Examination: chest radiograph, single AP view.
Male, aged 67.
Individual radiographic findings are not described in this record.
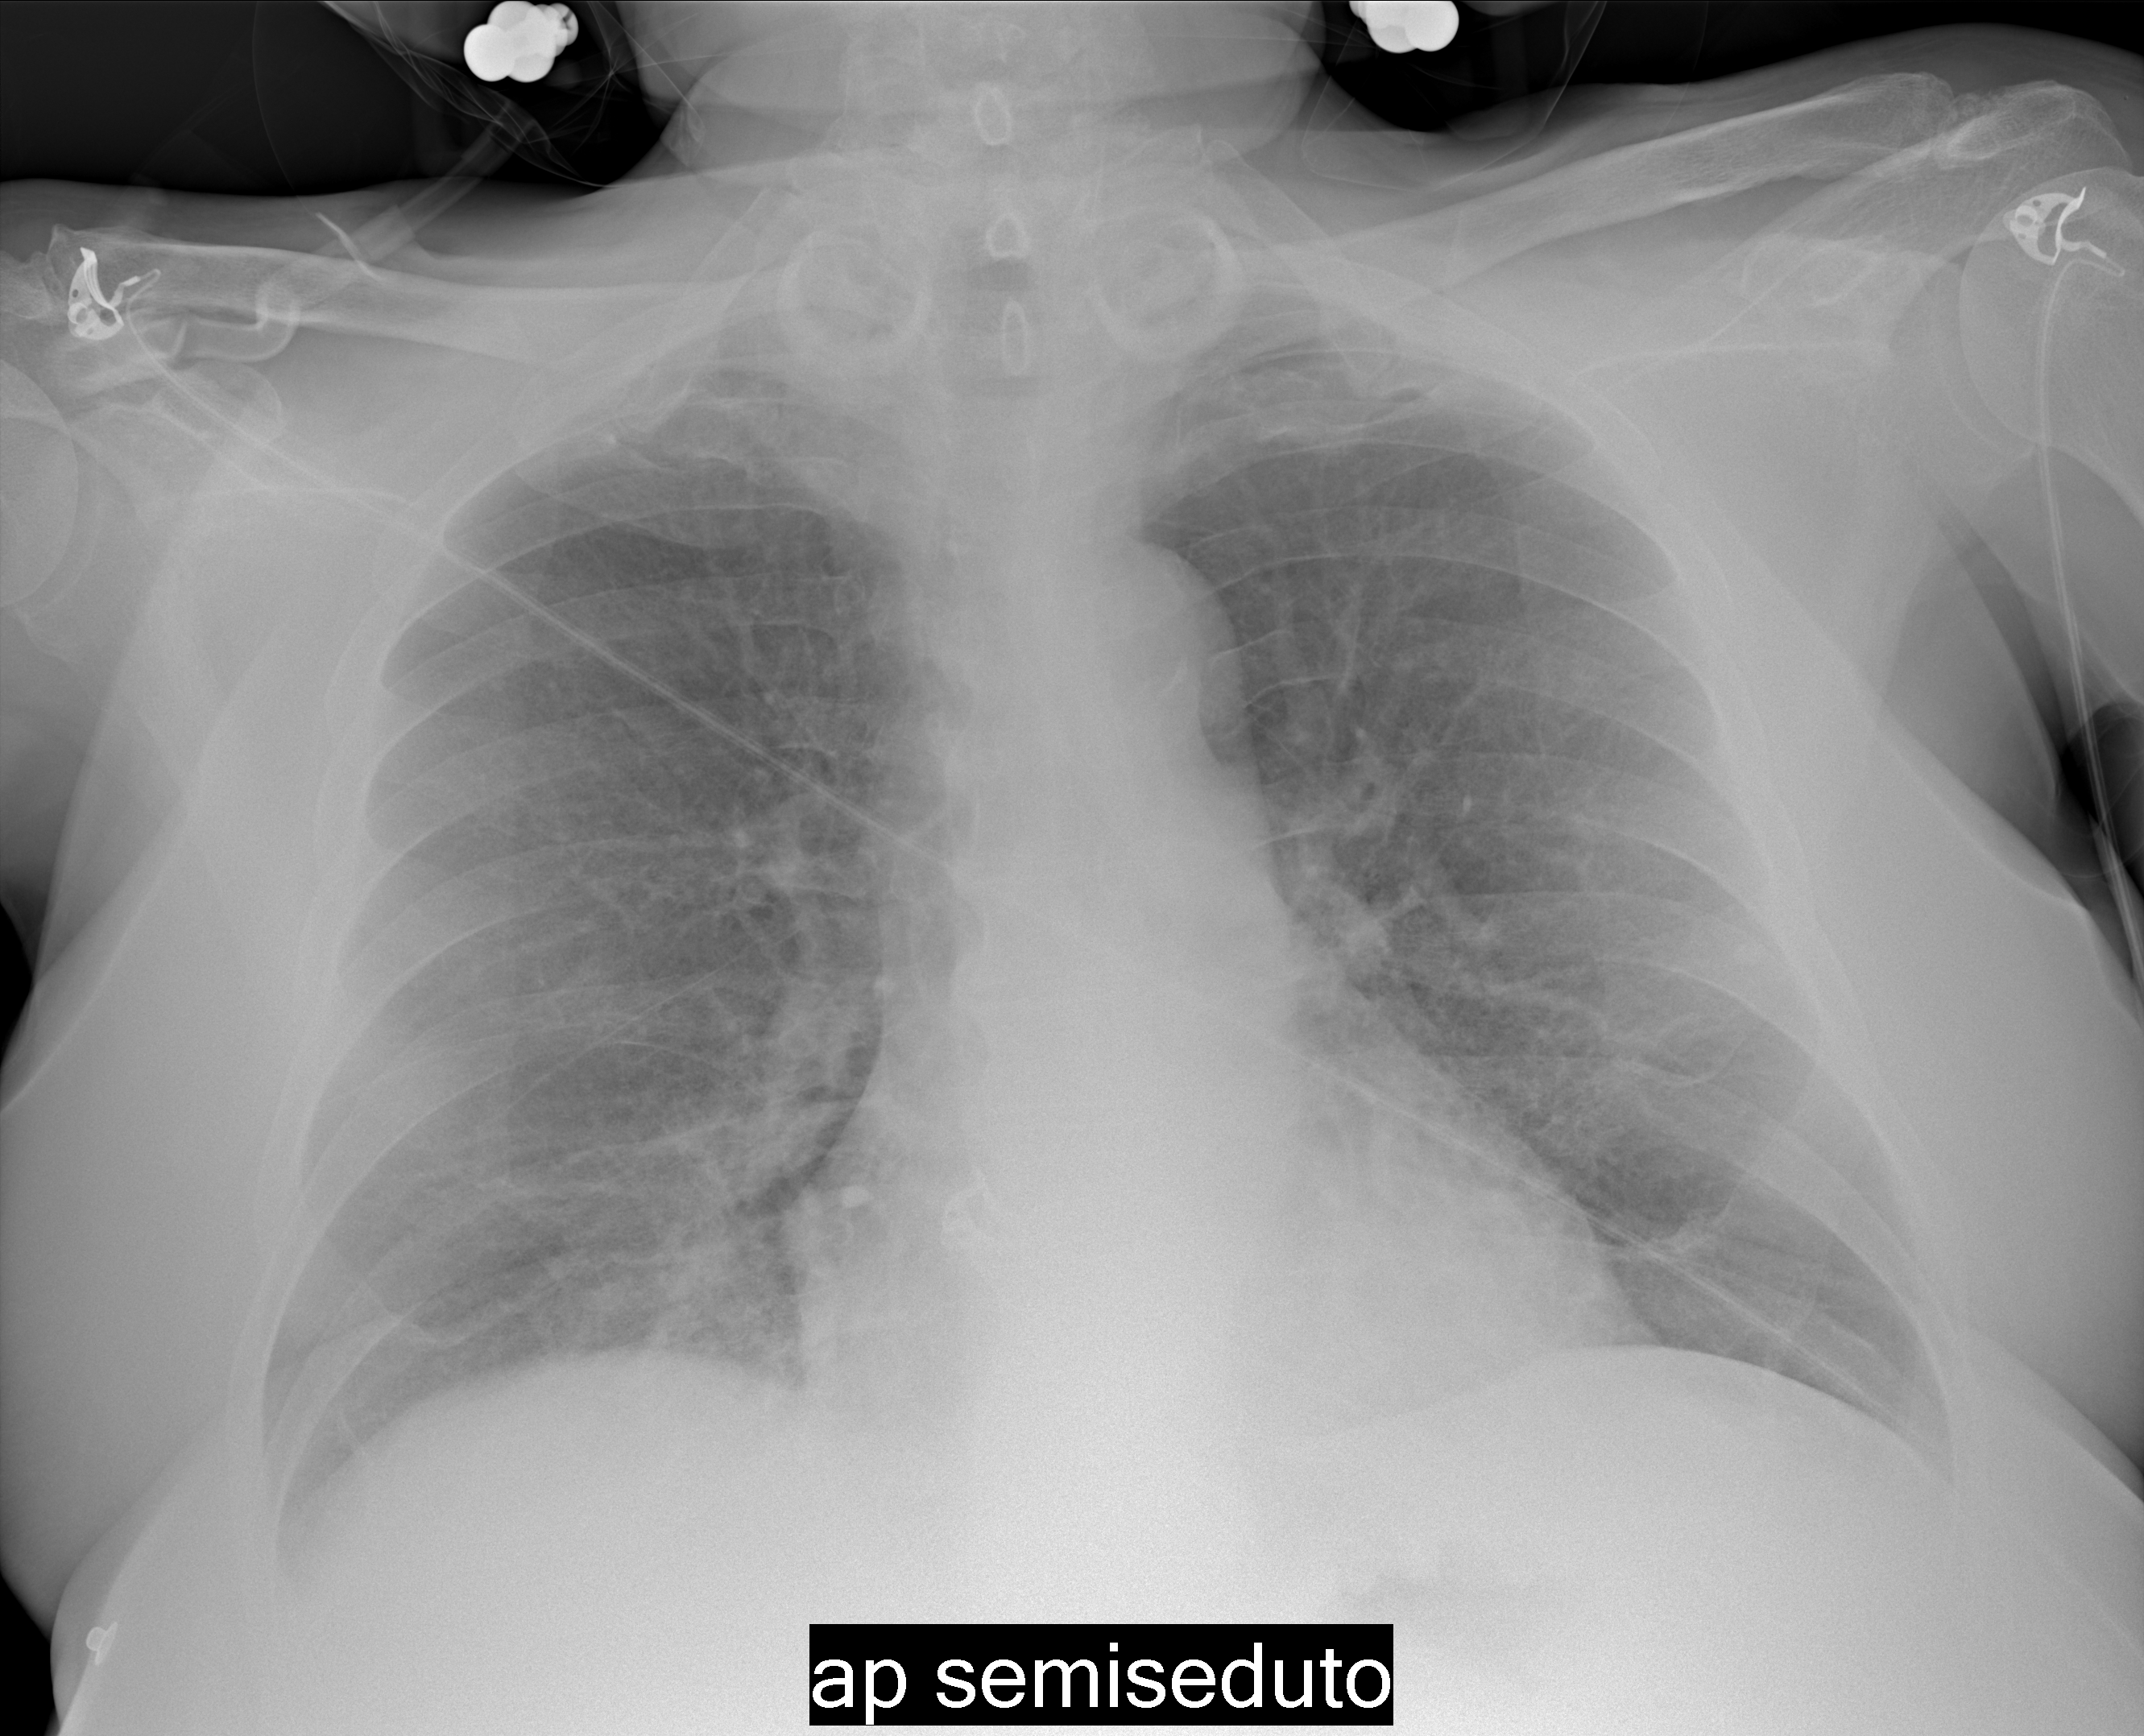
SARS-CoV-2 swab:
Positive.
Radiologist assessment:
No apparent lung abnormality.